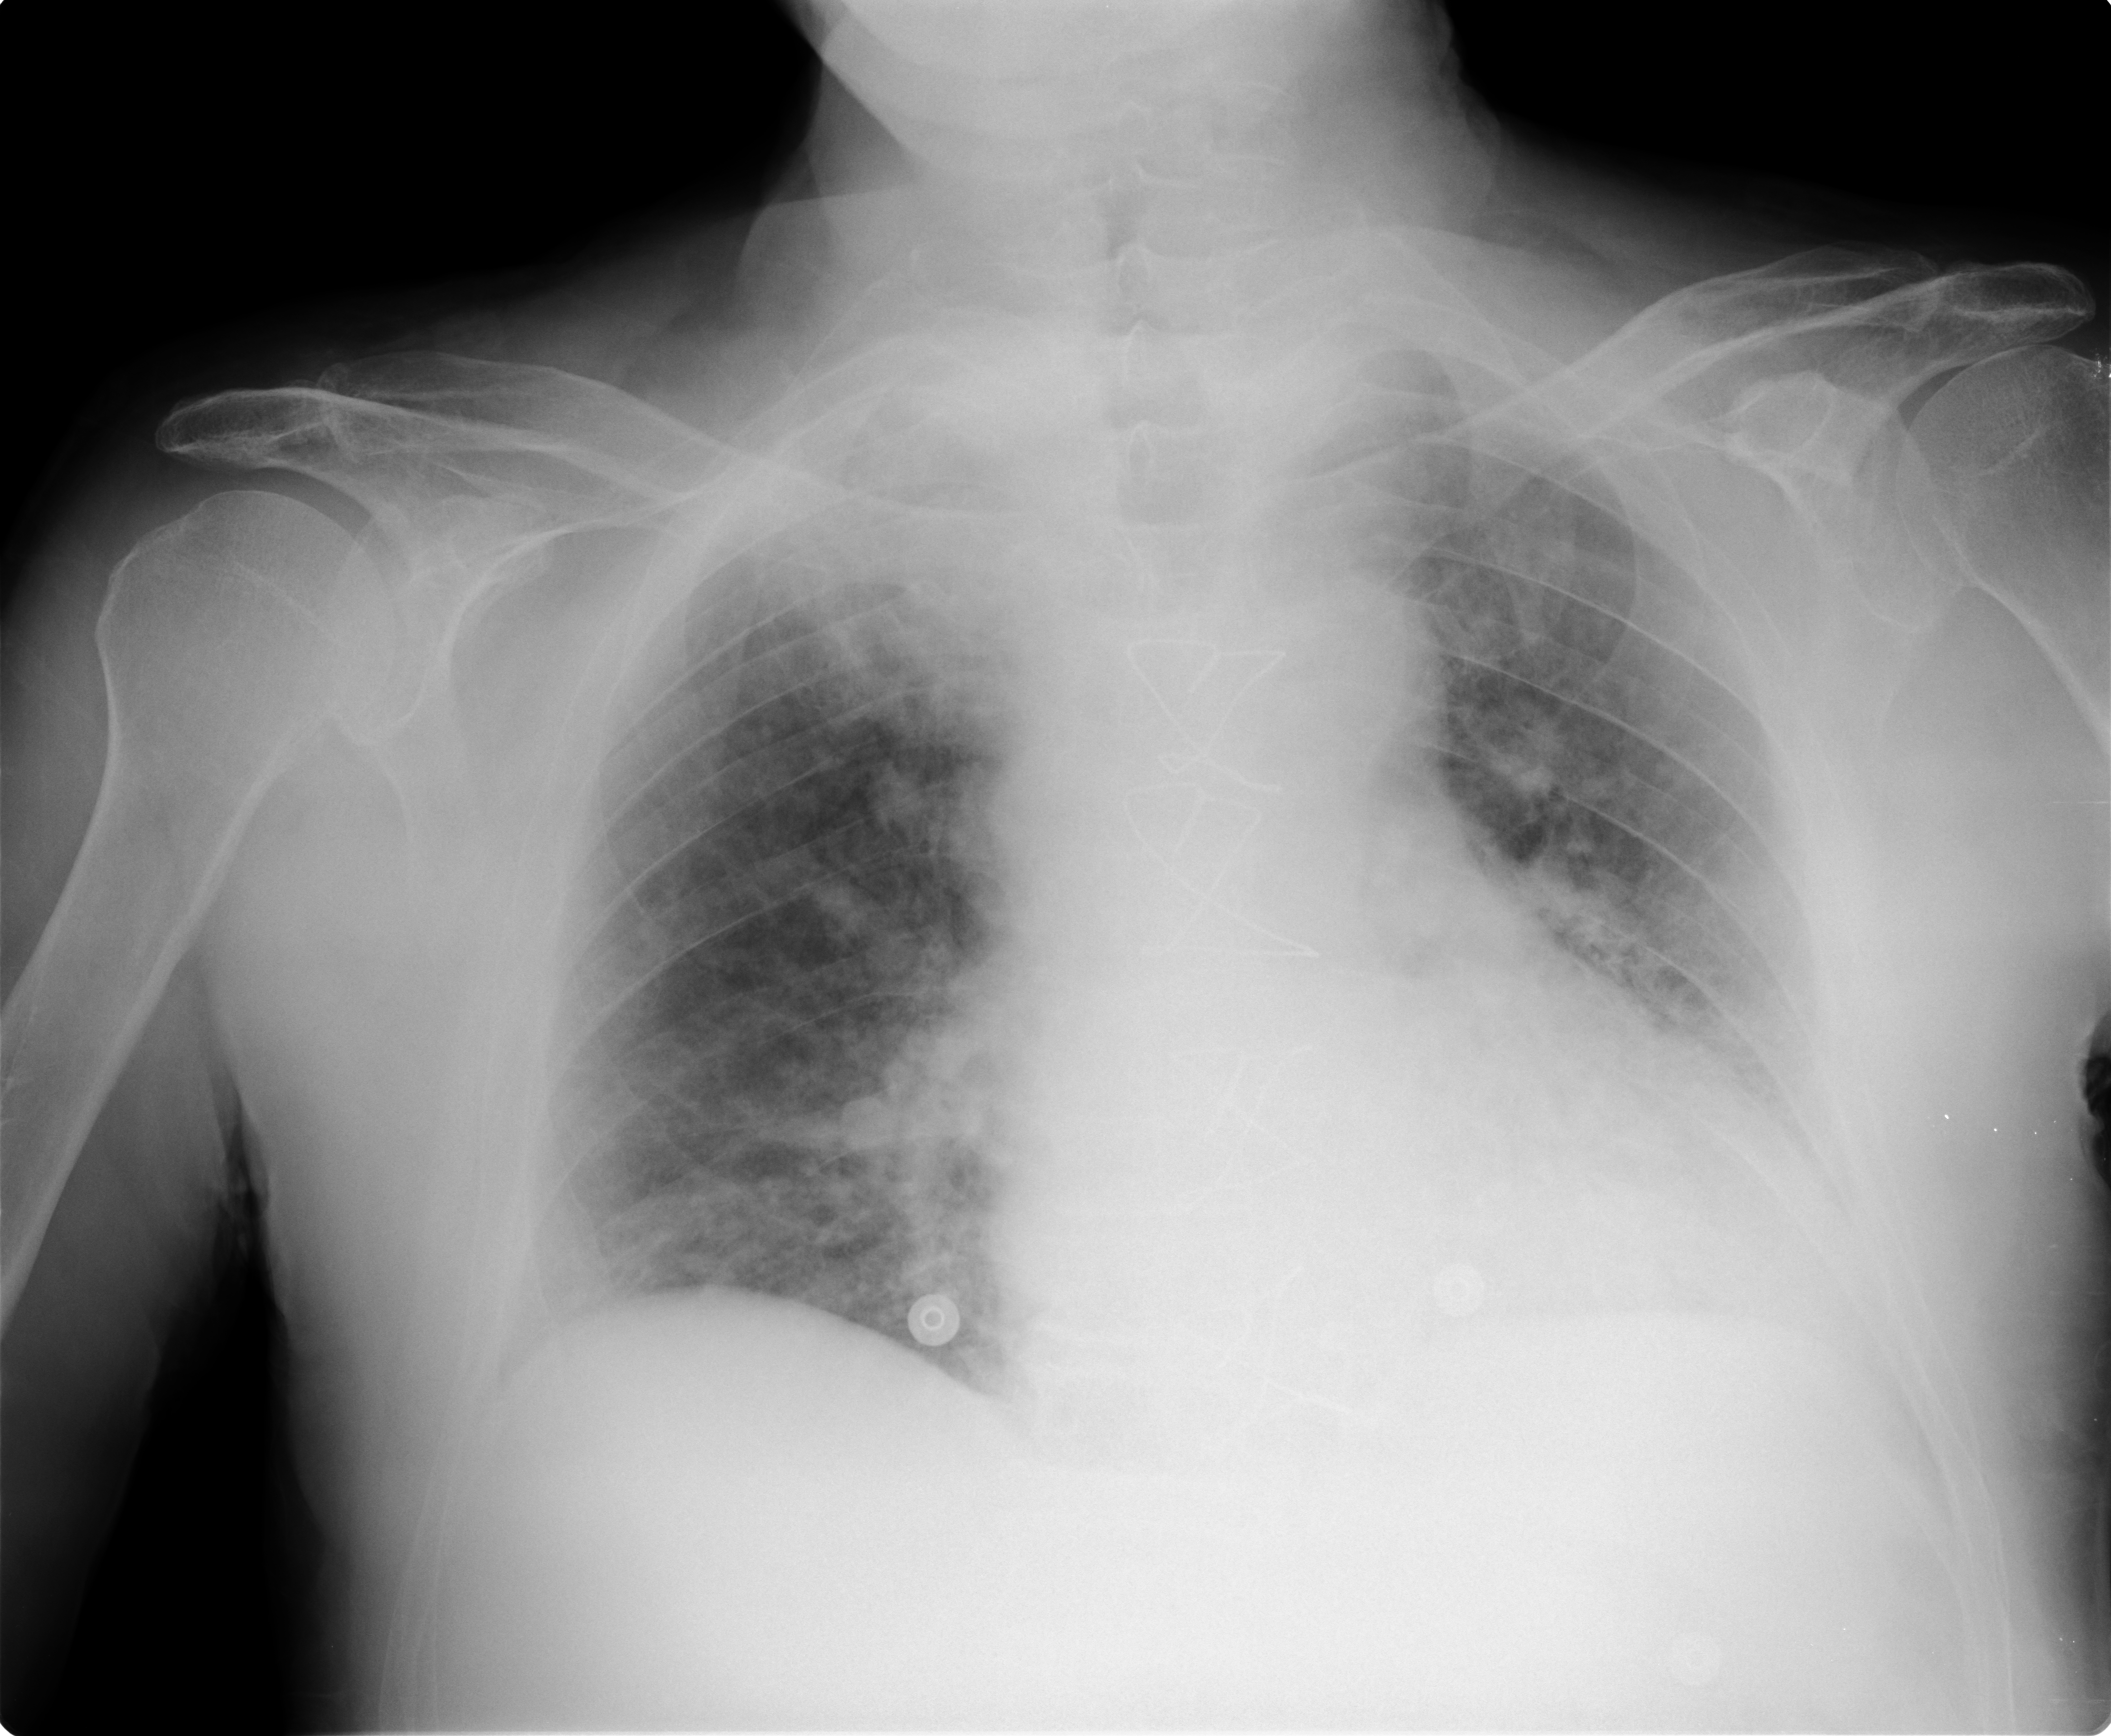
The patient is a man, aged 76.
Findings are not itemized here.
Chest radiograph.
Radiologists recorded an abnormal finding.
The nasopharyngeal swab was positive for SARS-CoV-2.